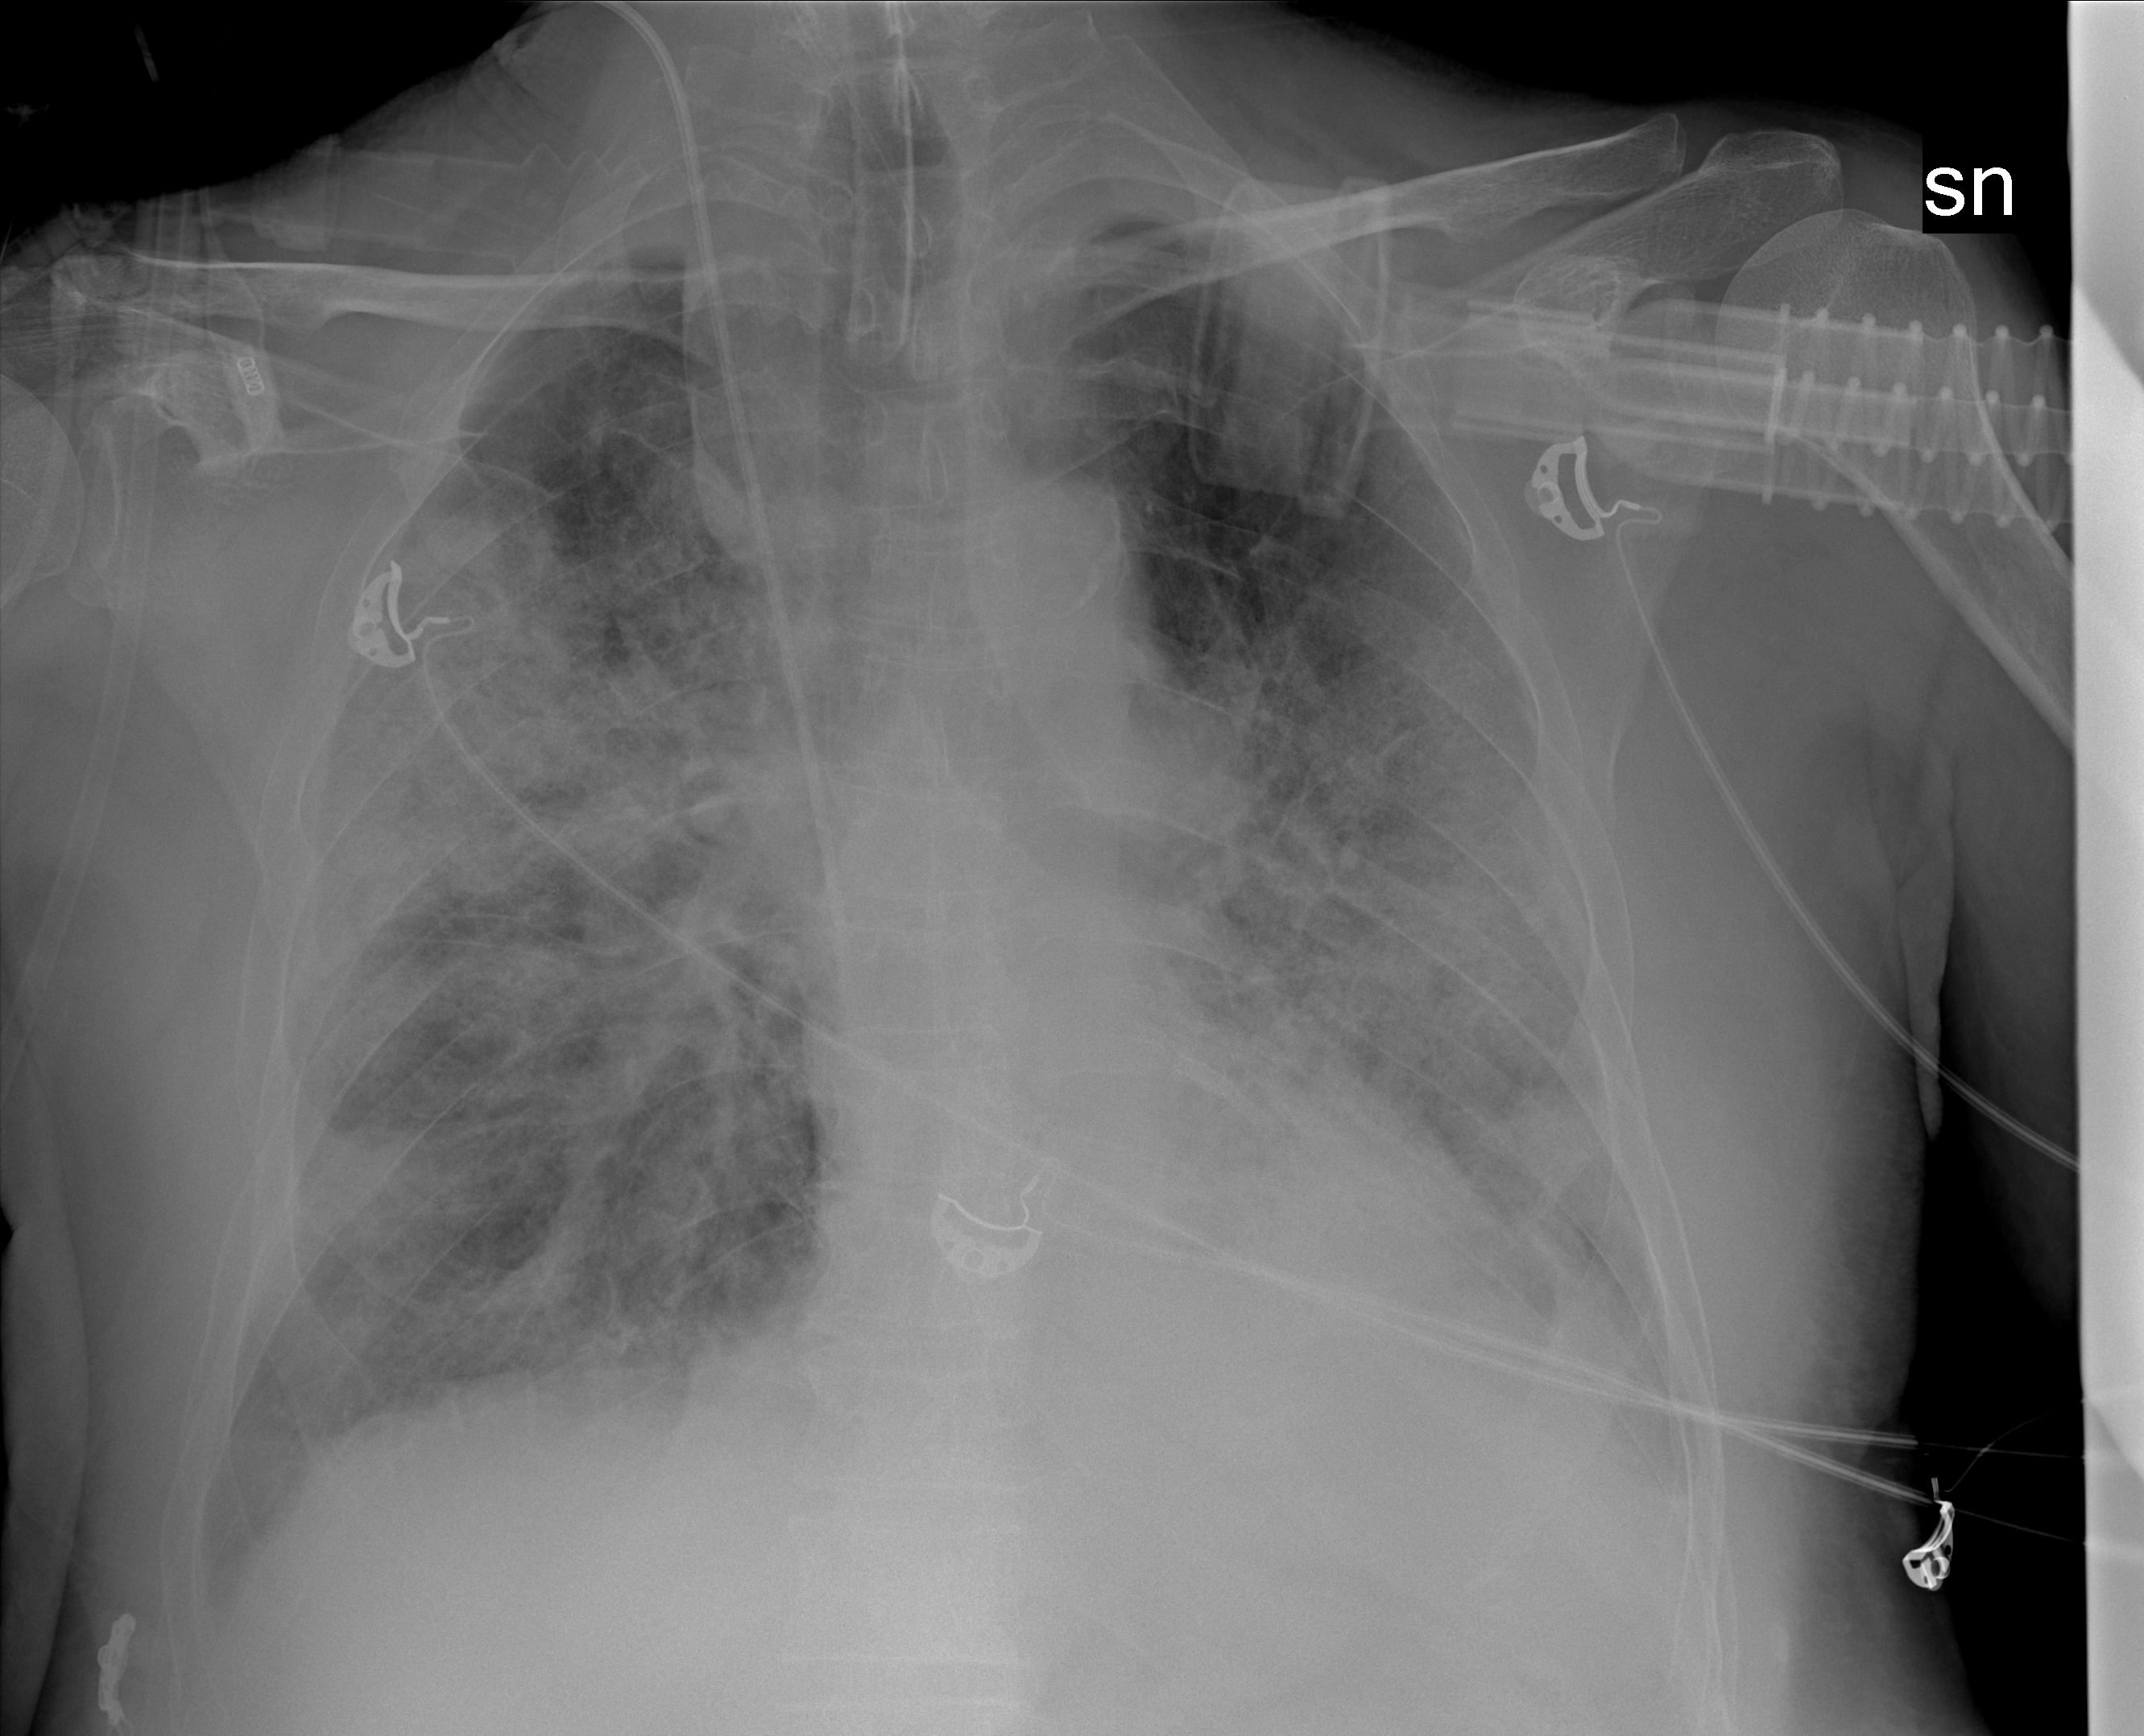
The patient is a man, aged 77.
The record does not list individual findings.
This is a chest radiograph in the AP (anteroposterior) projection.
A radiological abnormality was recorded on review by radiologists.
The patient's COVID-19 swab test came back positive.